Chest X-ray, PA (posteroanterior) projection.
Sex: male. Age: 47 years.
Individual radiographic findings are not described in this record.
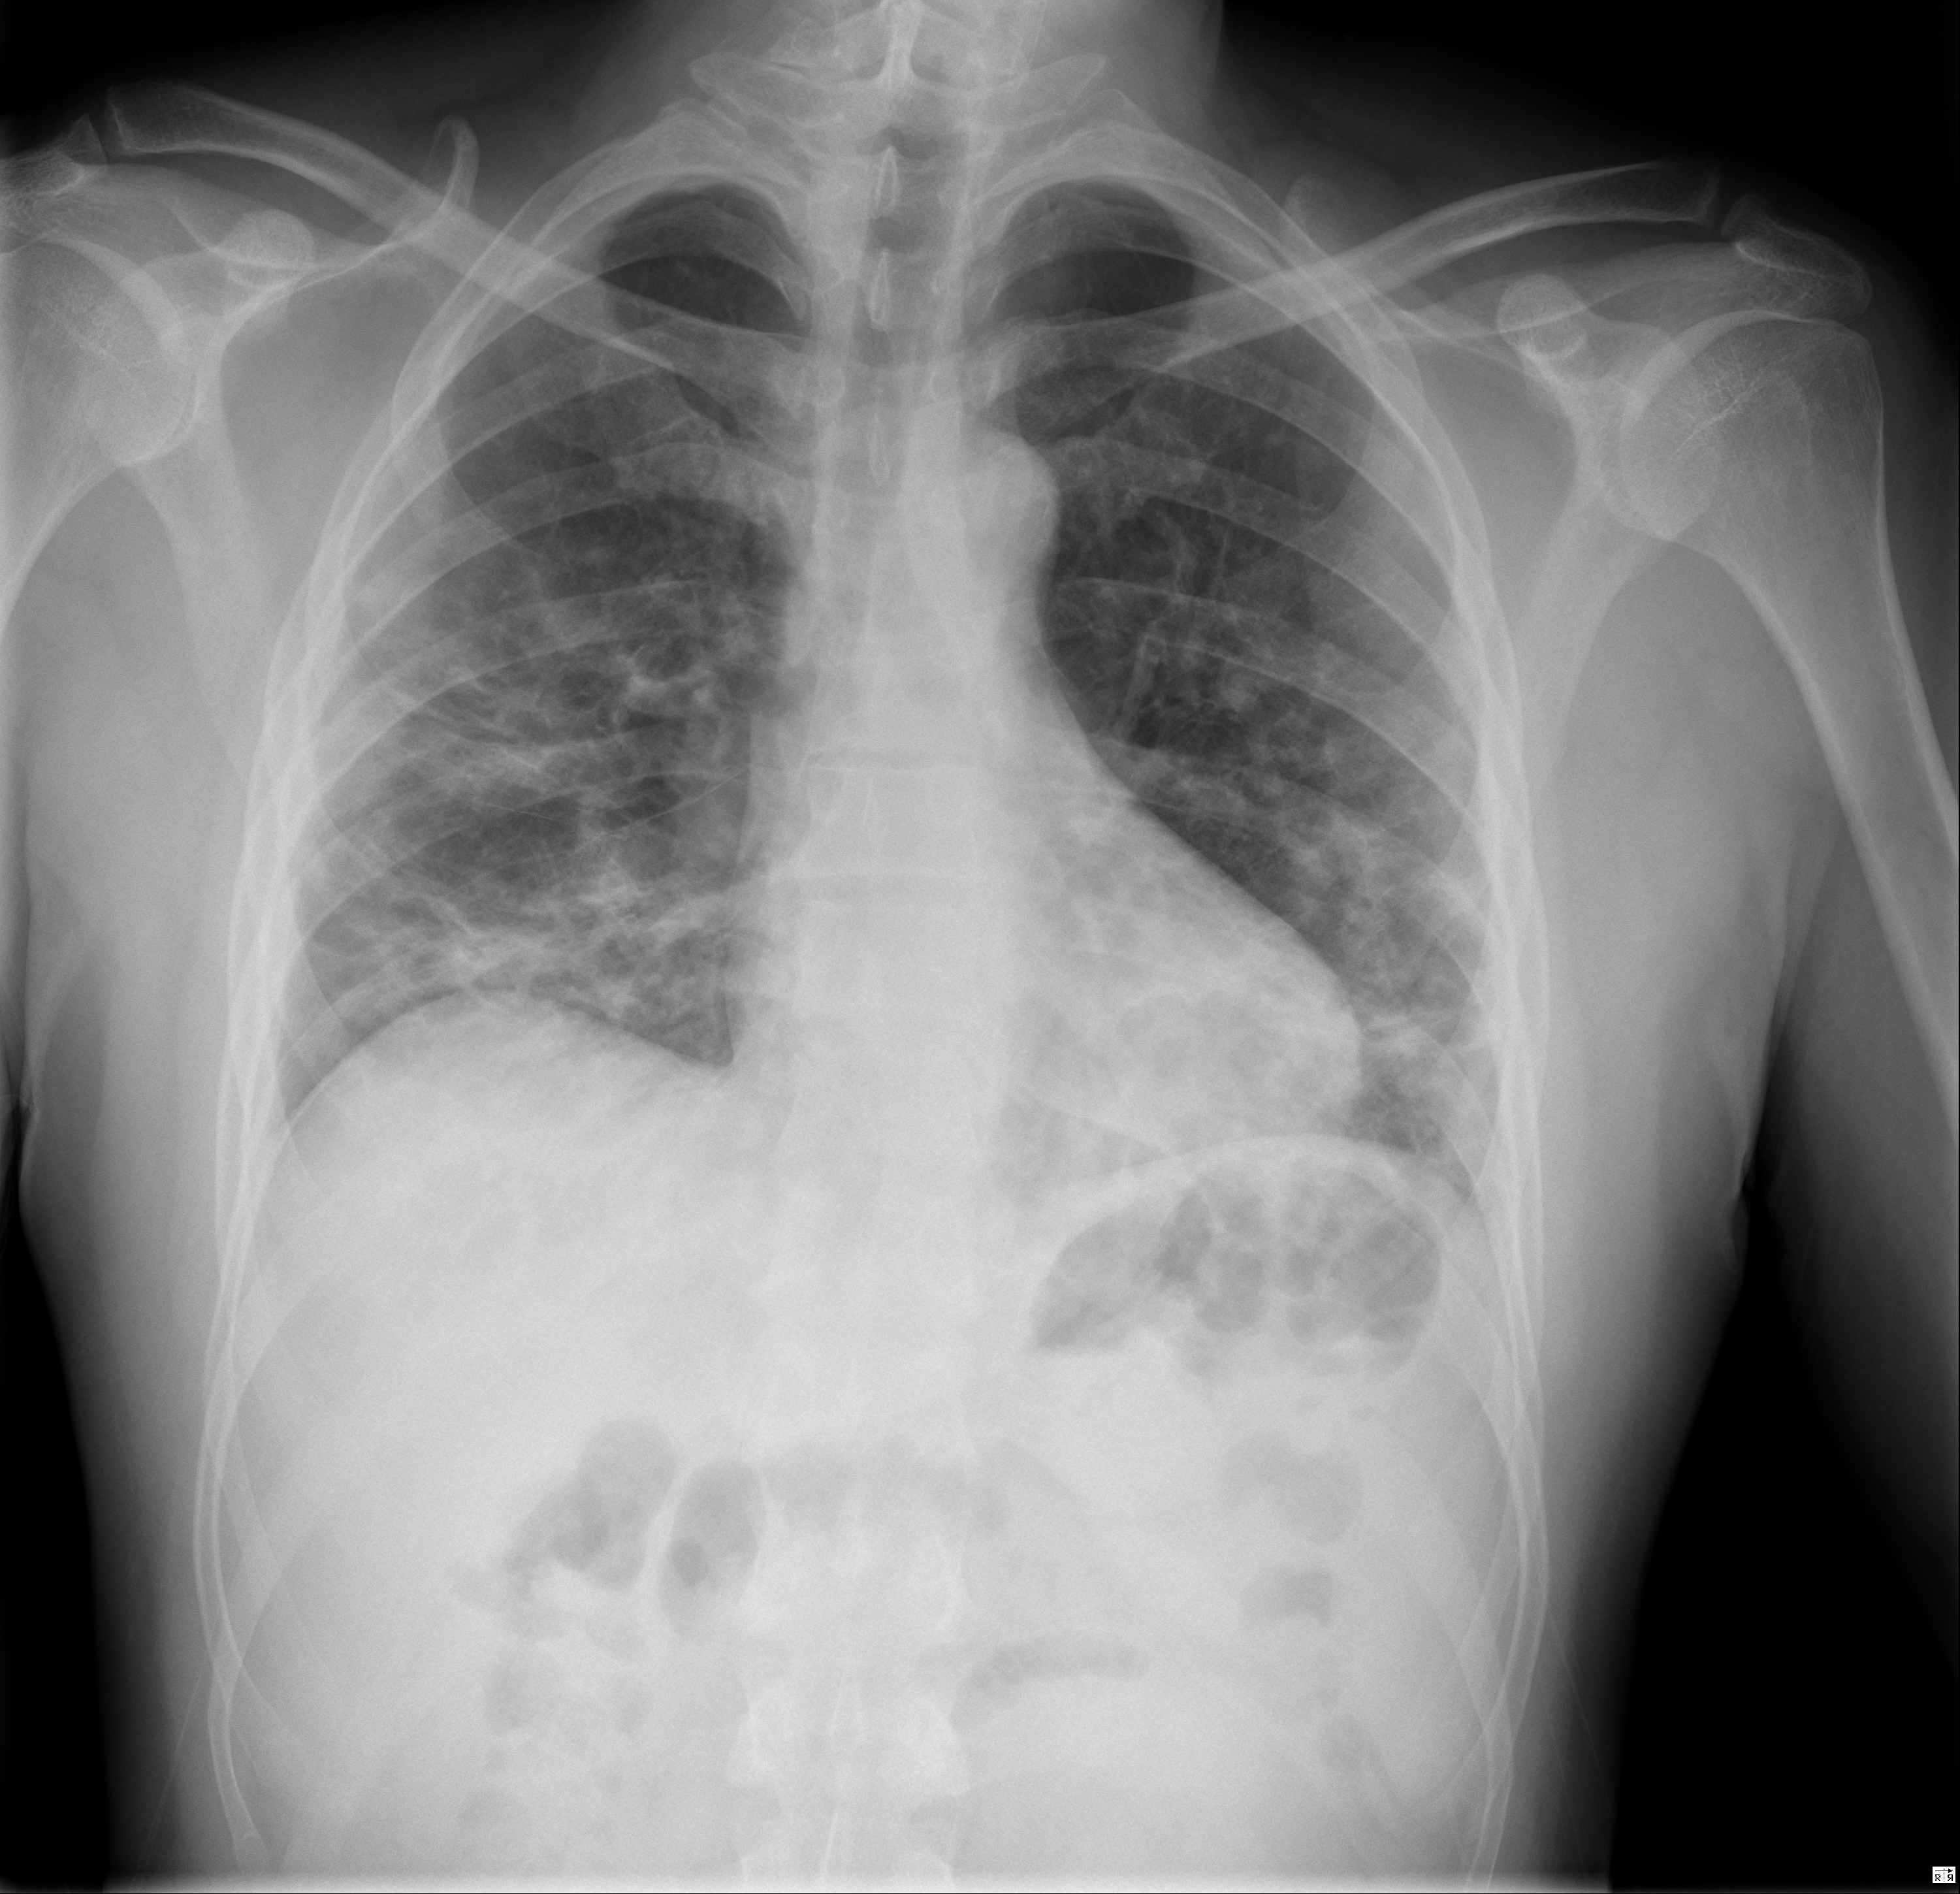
A nasopharyngeal swab confirmed SARS-CoV-2 infection in this patient.